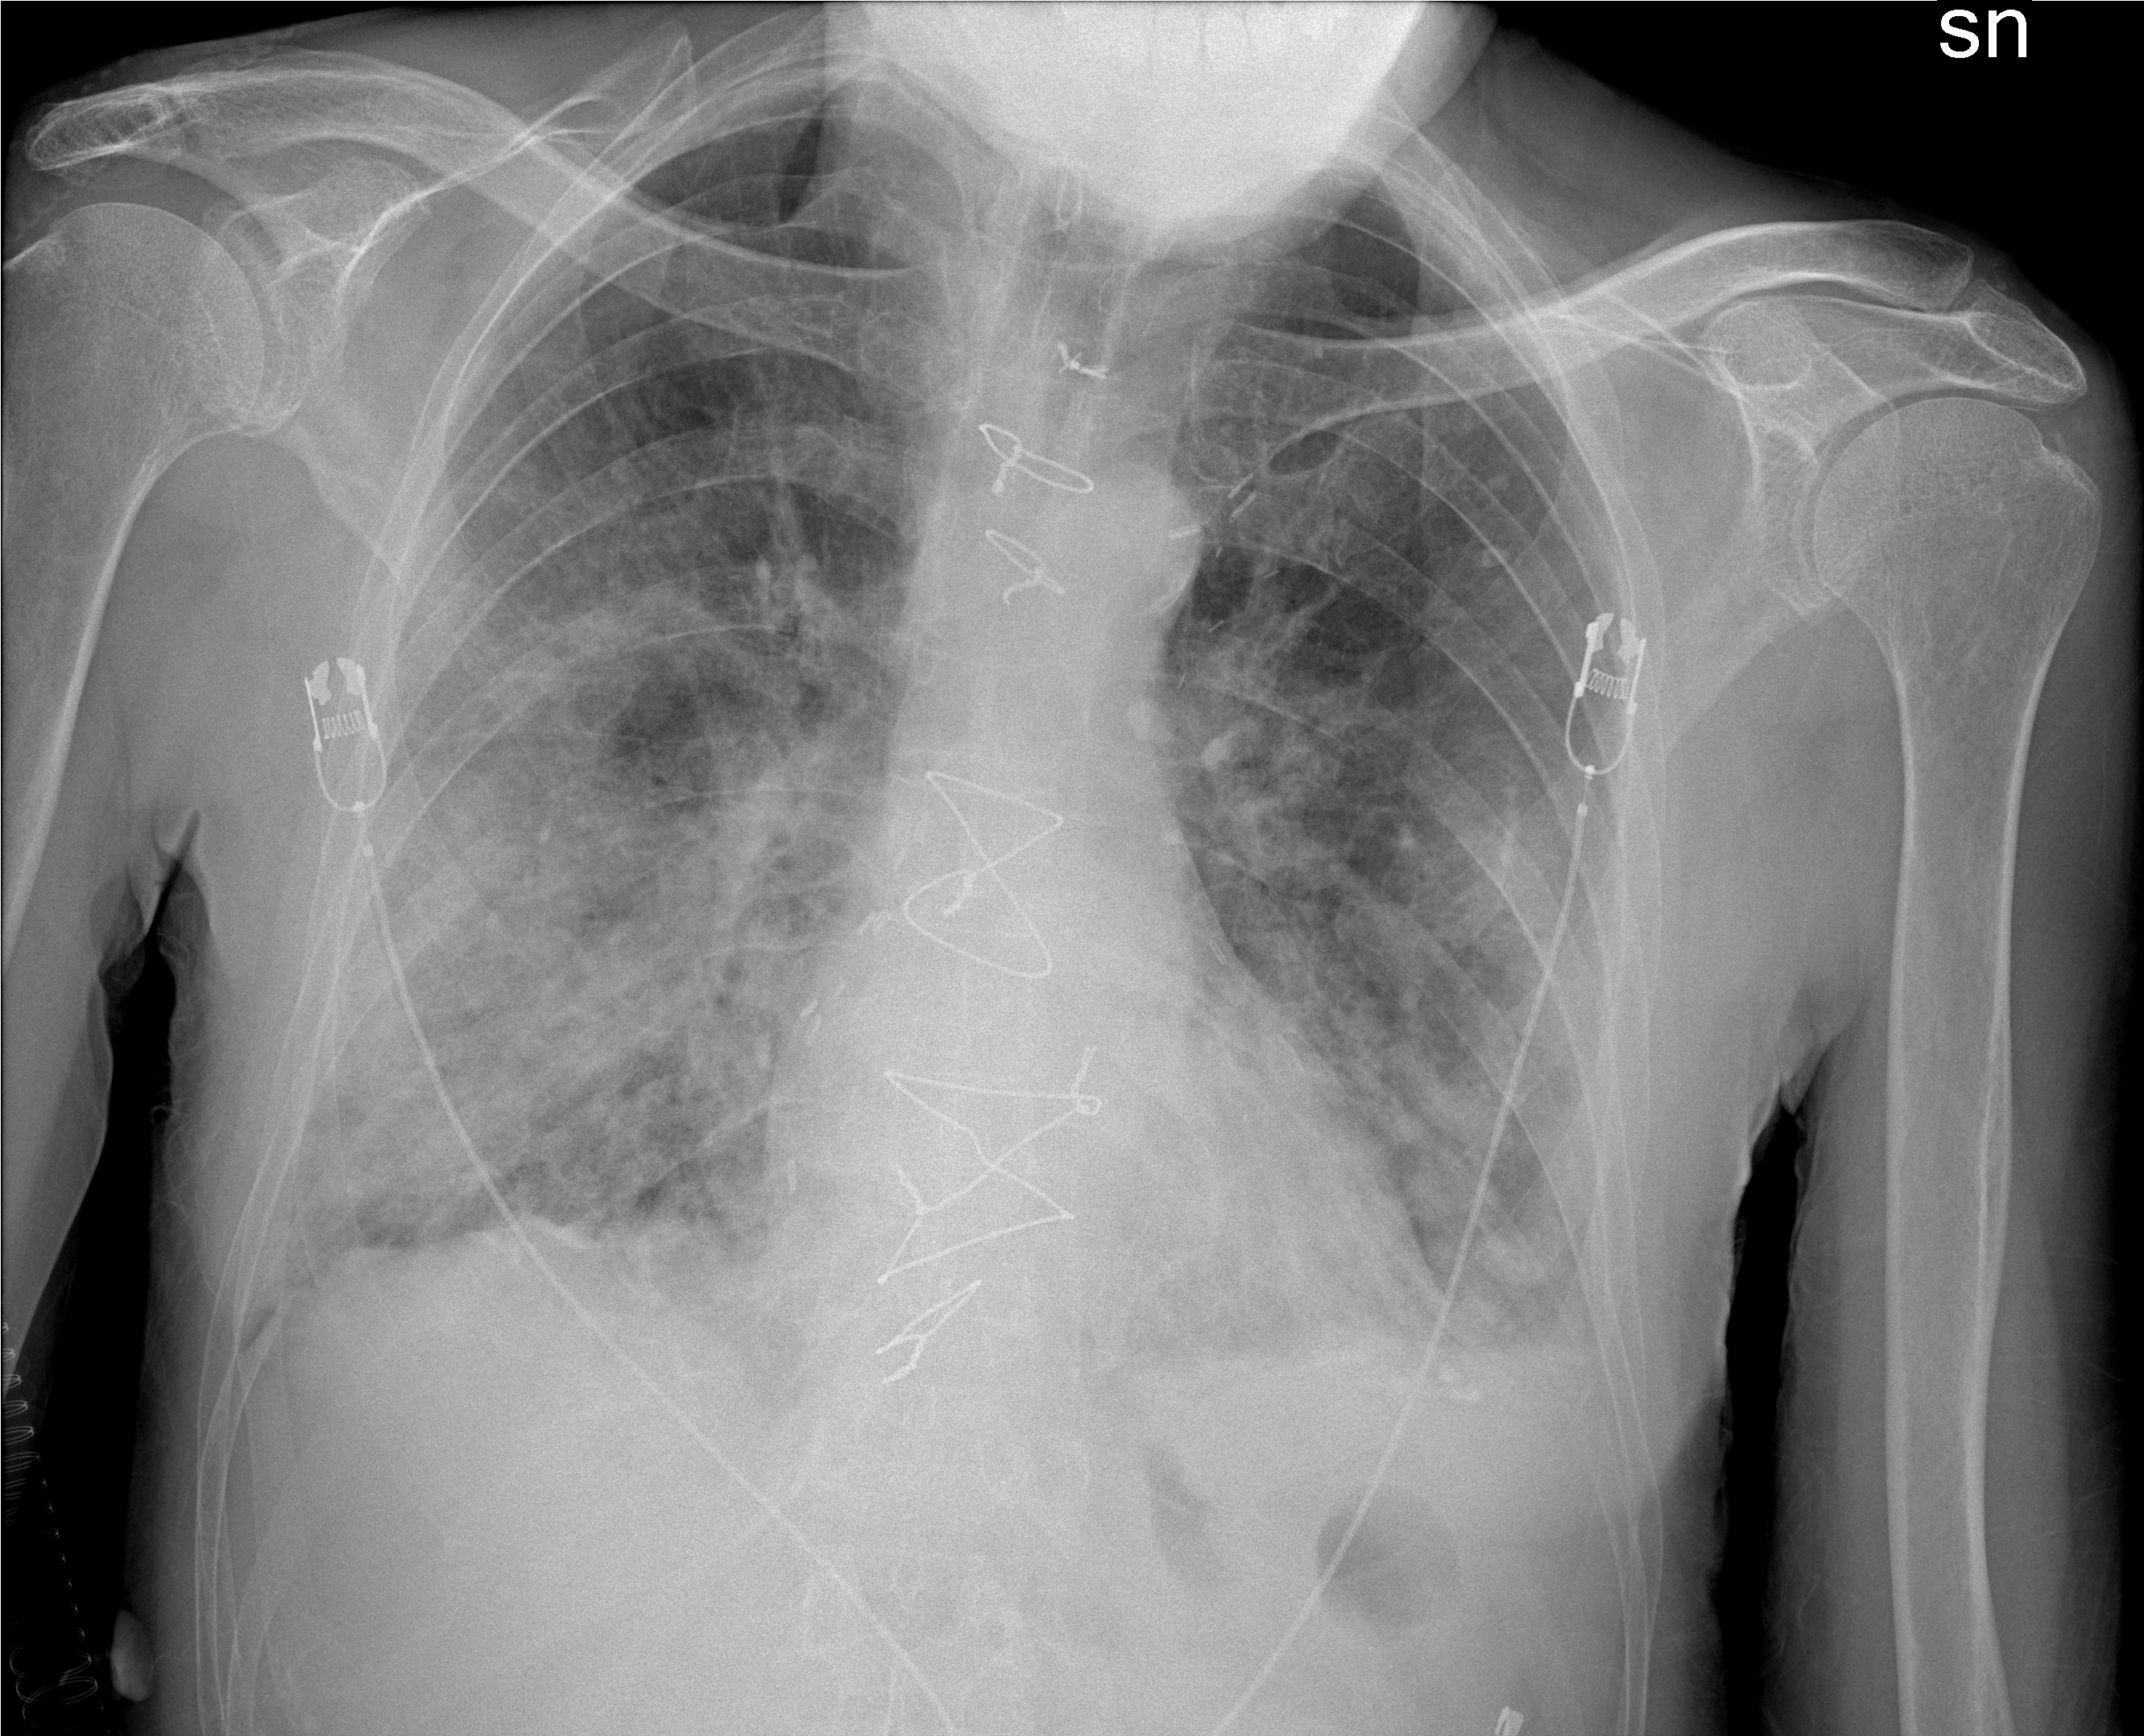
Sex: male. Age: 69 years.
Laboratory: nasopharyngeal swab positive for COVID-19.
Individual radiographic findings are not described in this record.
Chest X-ray, AP projection.
On radiologist review, at least one radiological finding was present.